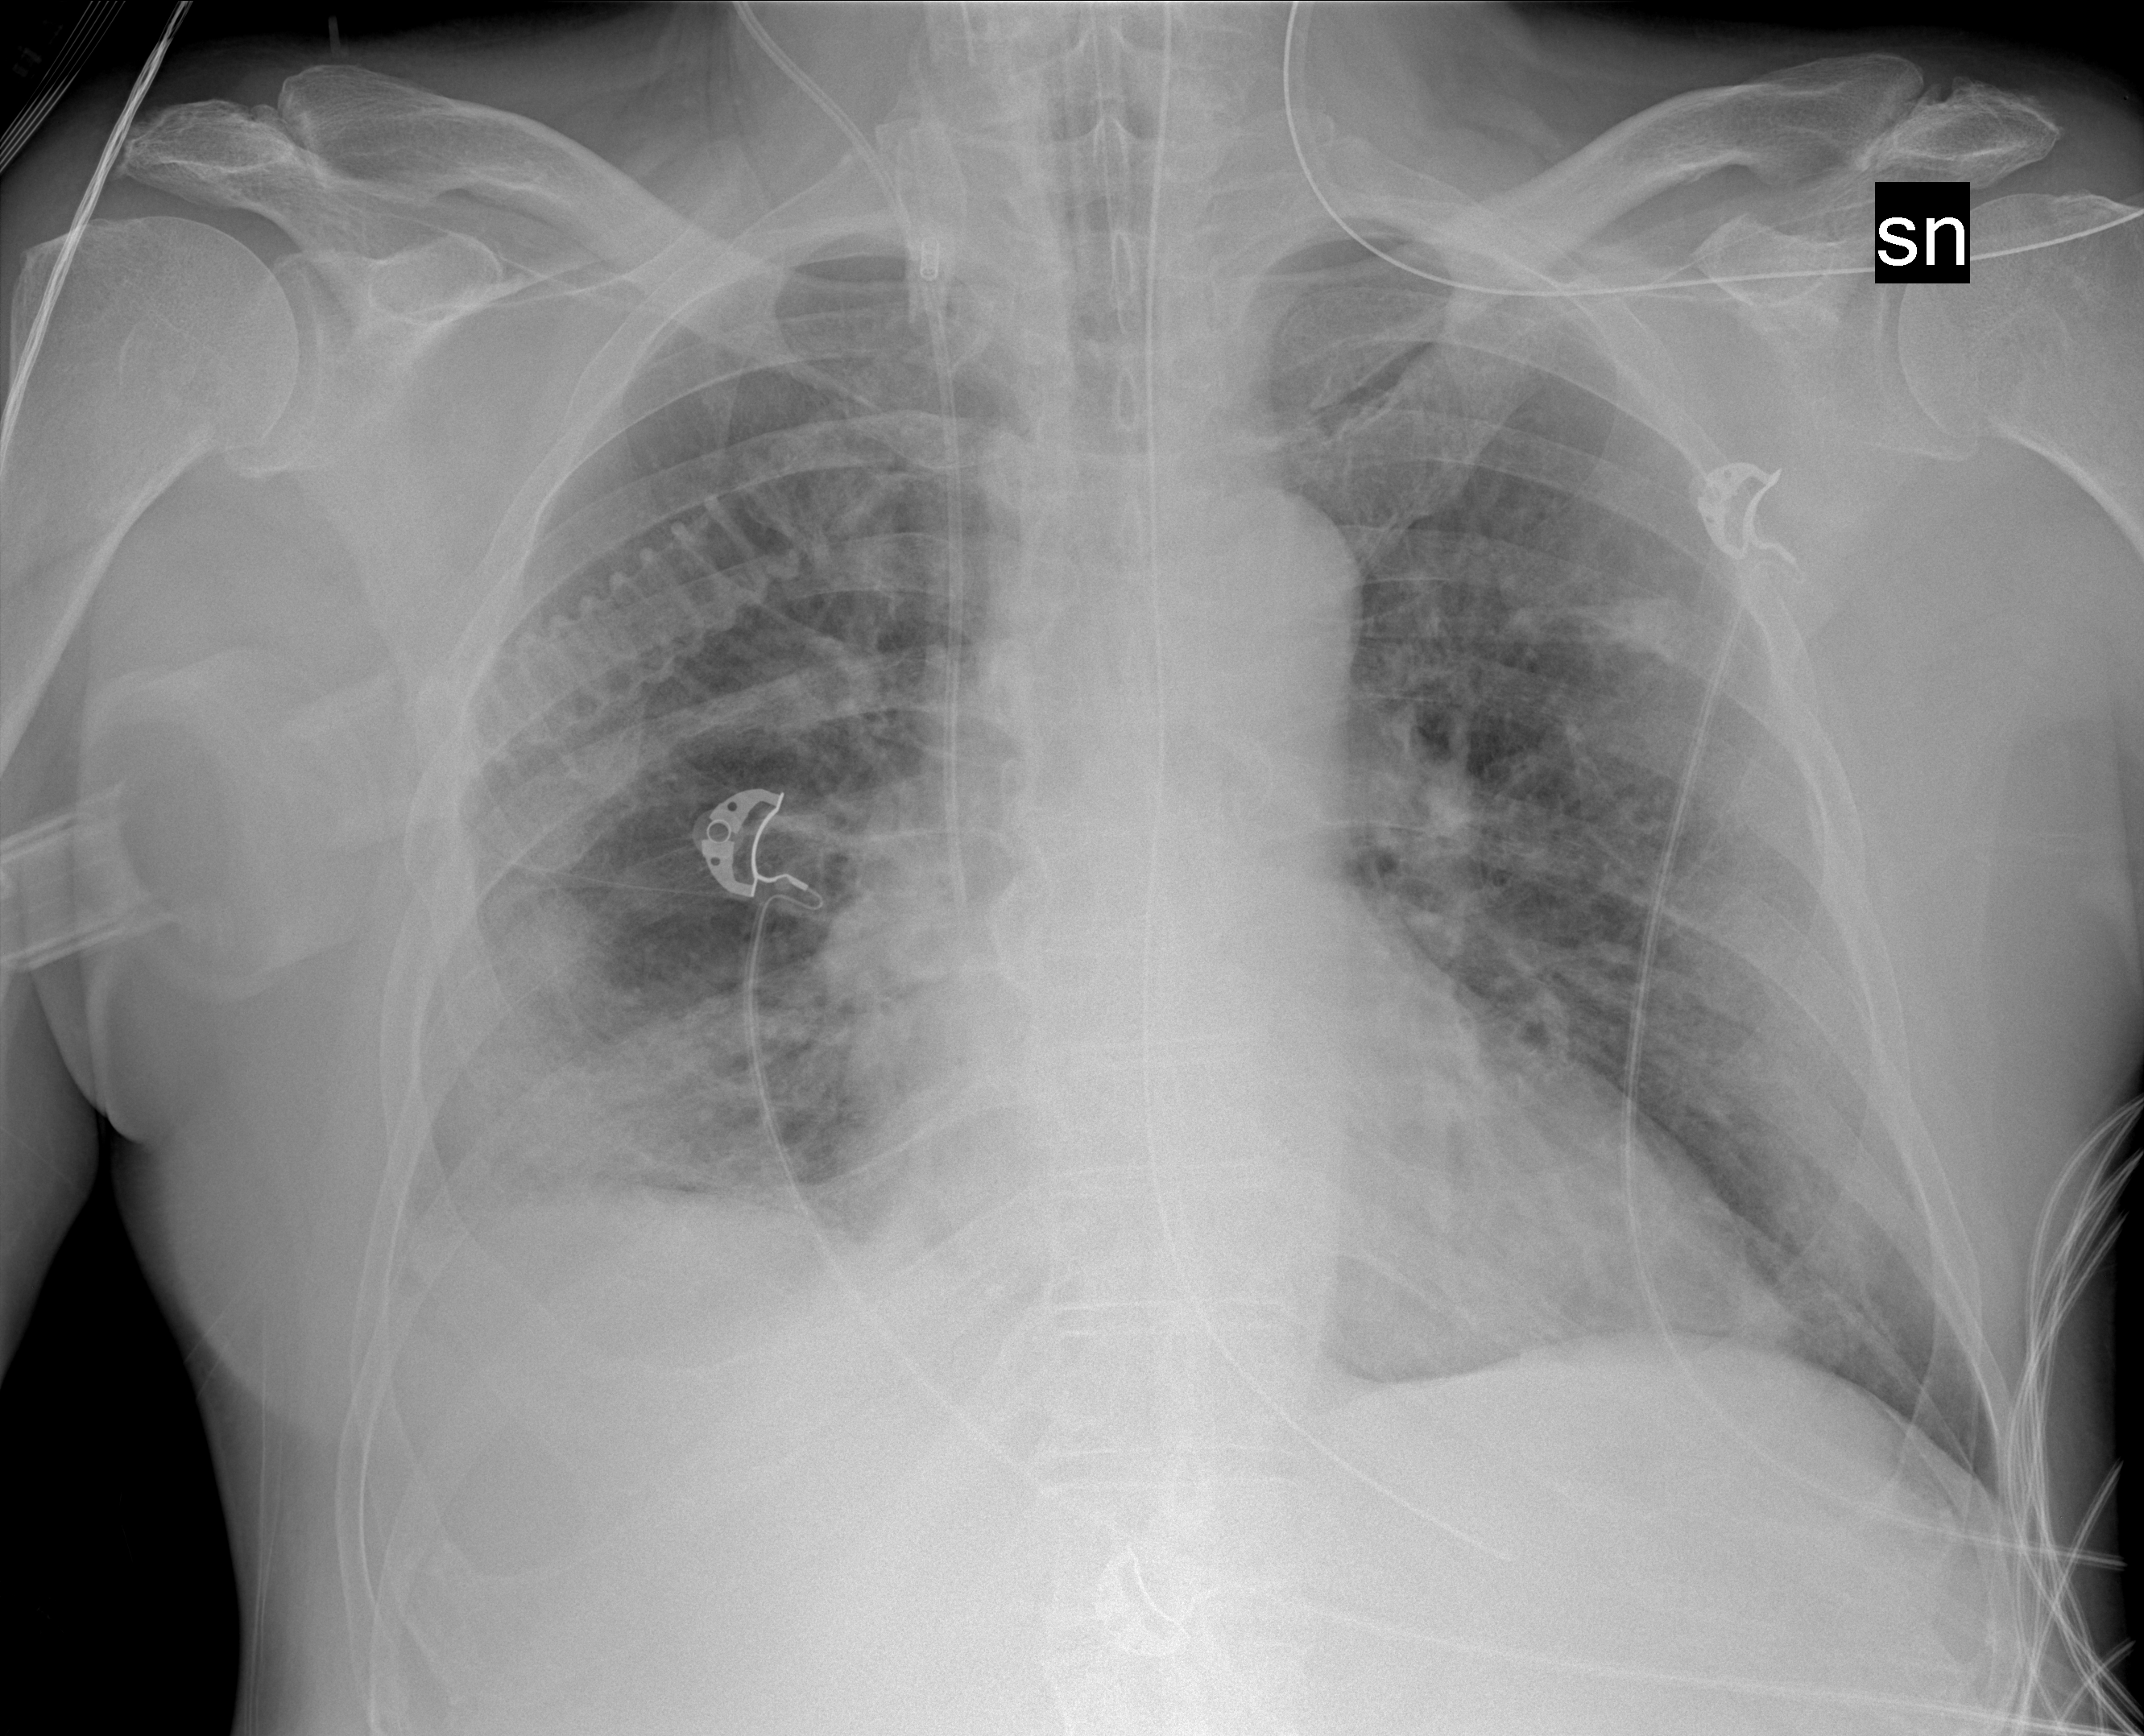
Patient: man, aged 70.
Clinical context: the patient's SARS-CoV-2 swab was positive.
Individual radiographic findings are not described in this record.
Radiograph of the thorax, AP (anteroposterior) projection.
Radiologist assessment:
Abnormal finding present.